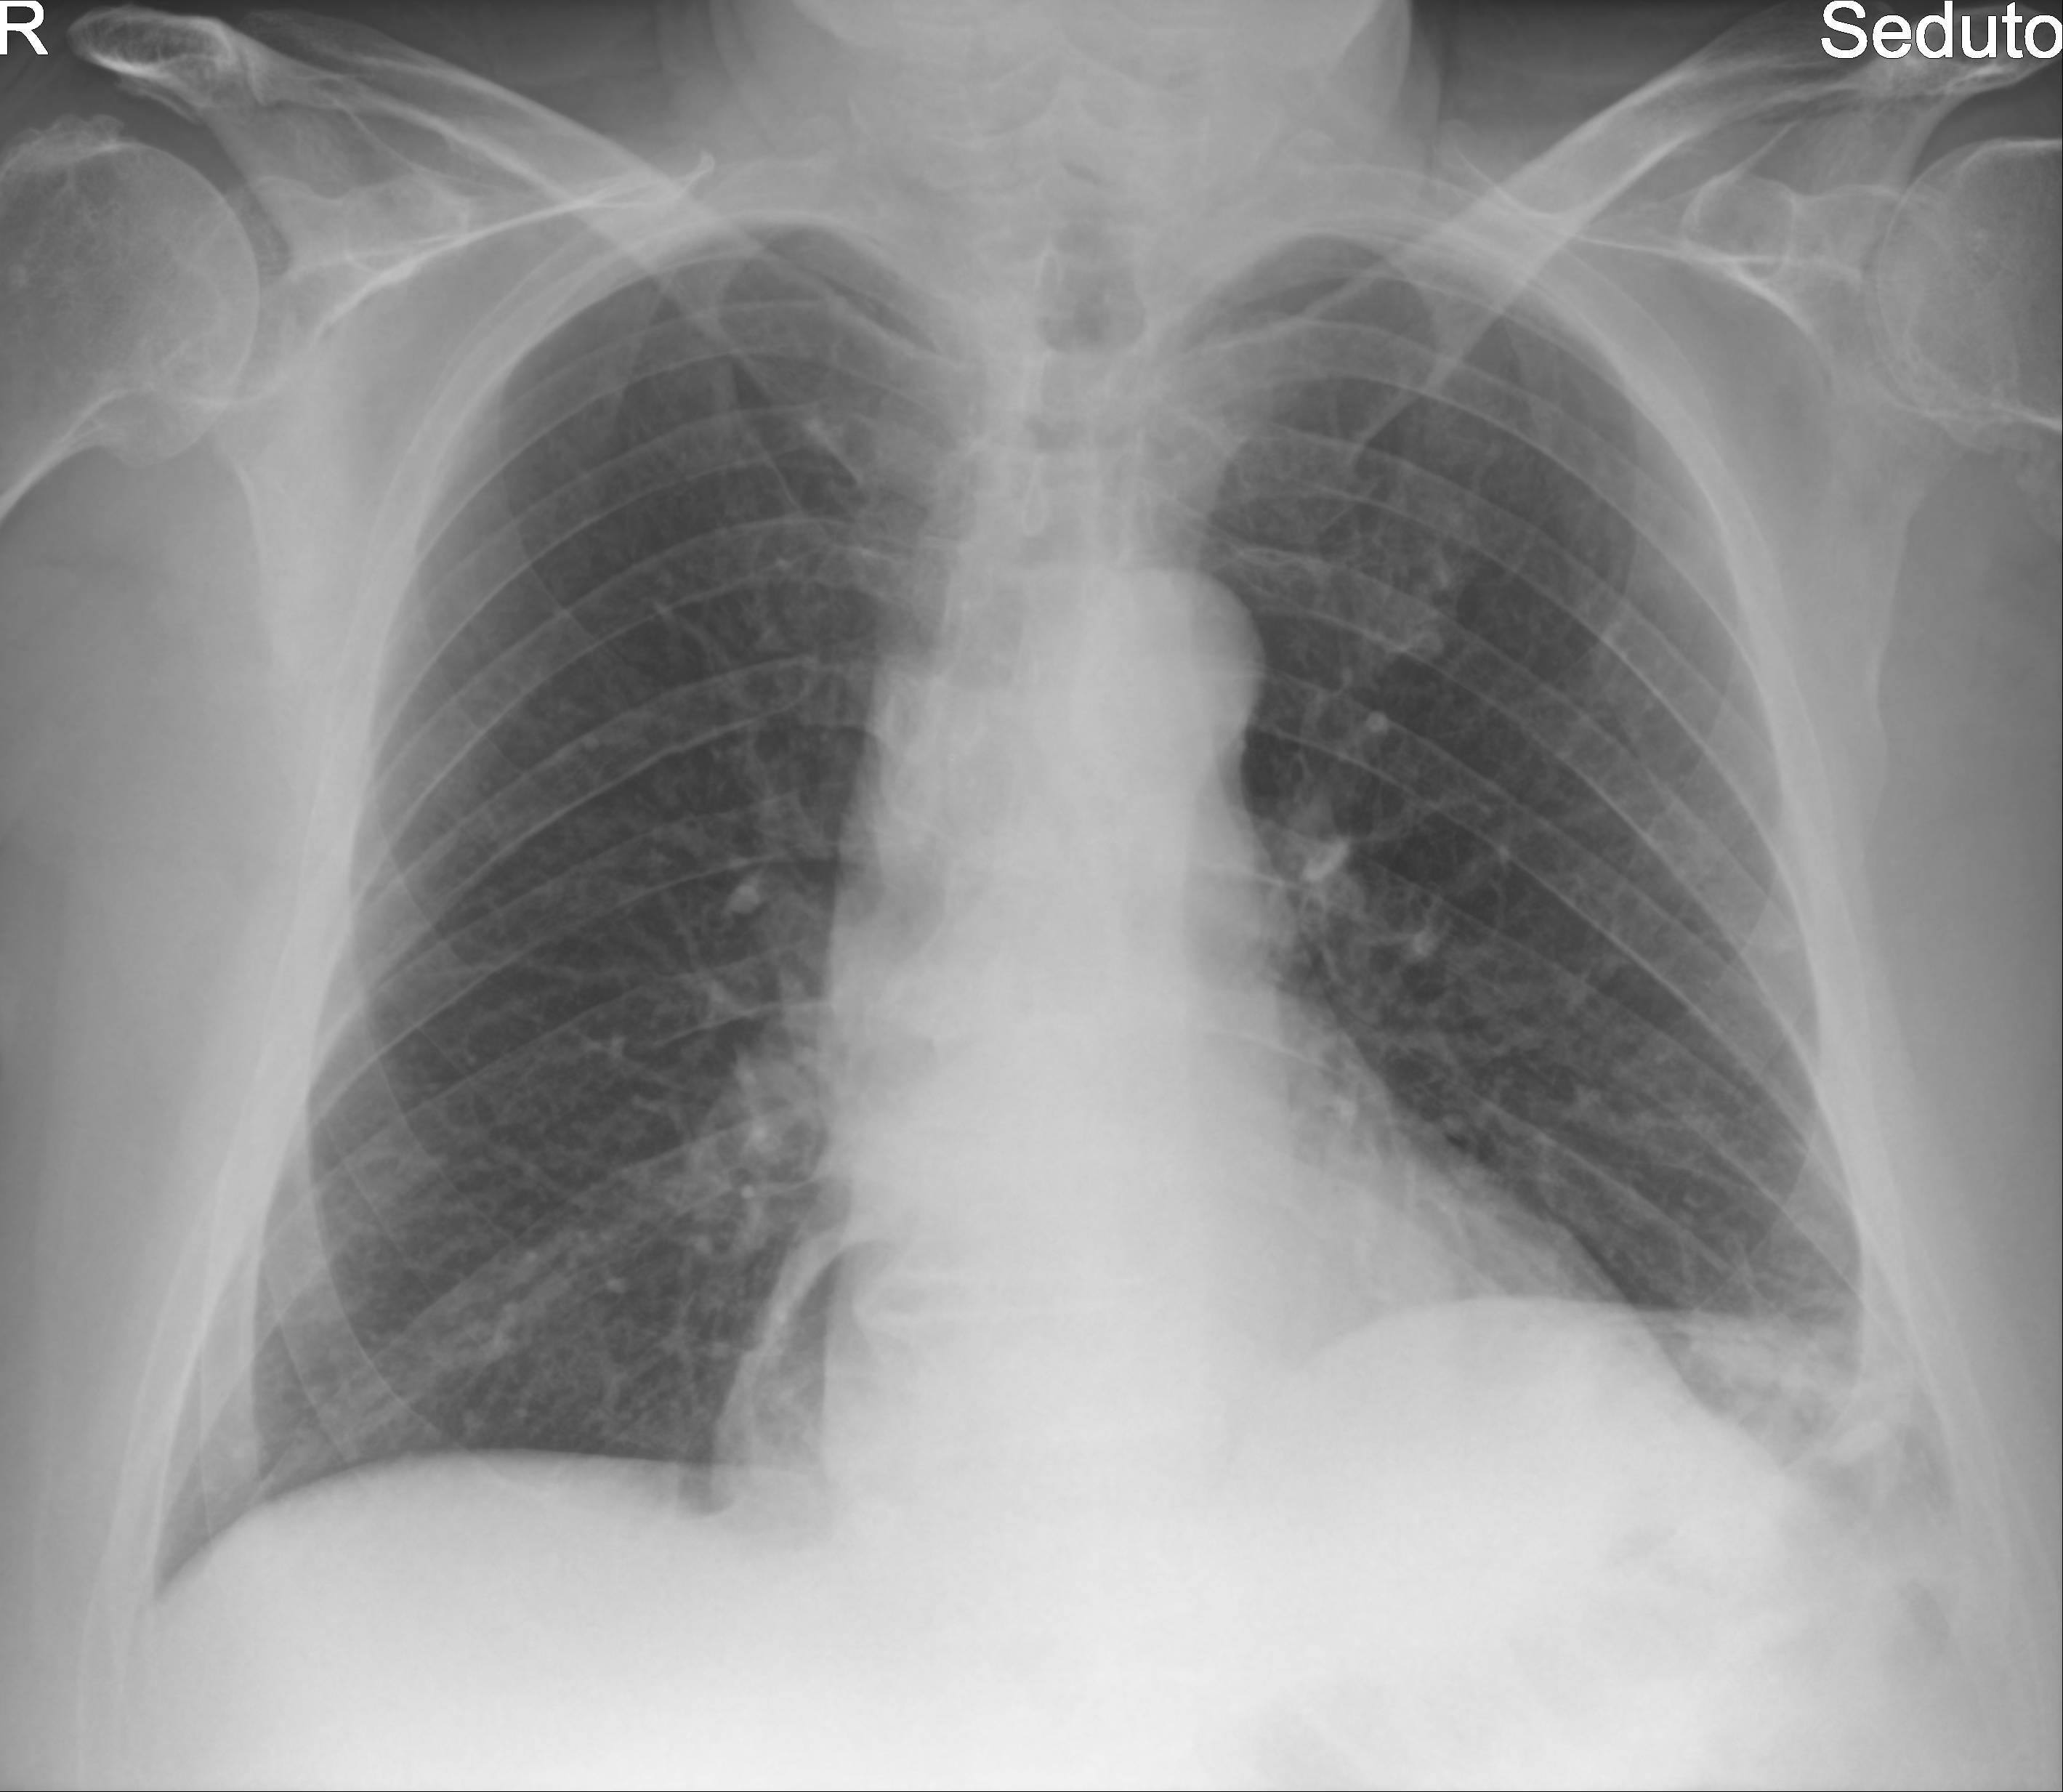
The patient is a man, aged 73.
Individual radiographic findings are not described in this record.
This is a chest radiograph in the AP projection.
The patient tested negative for COVID-19 on a nasopharyngeal swab.